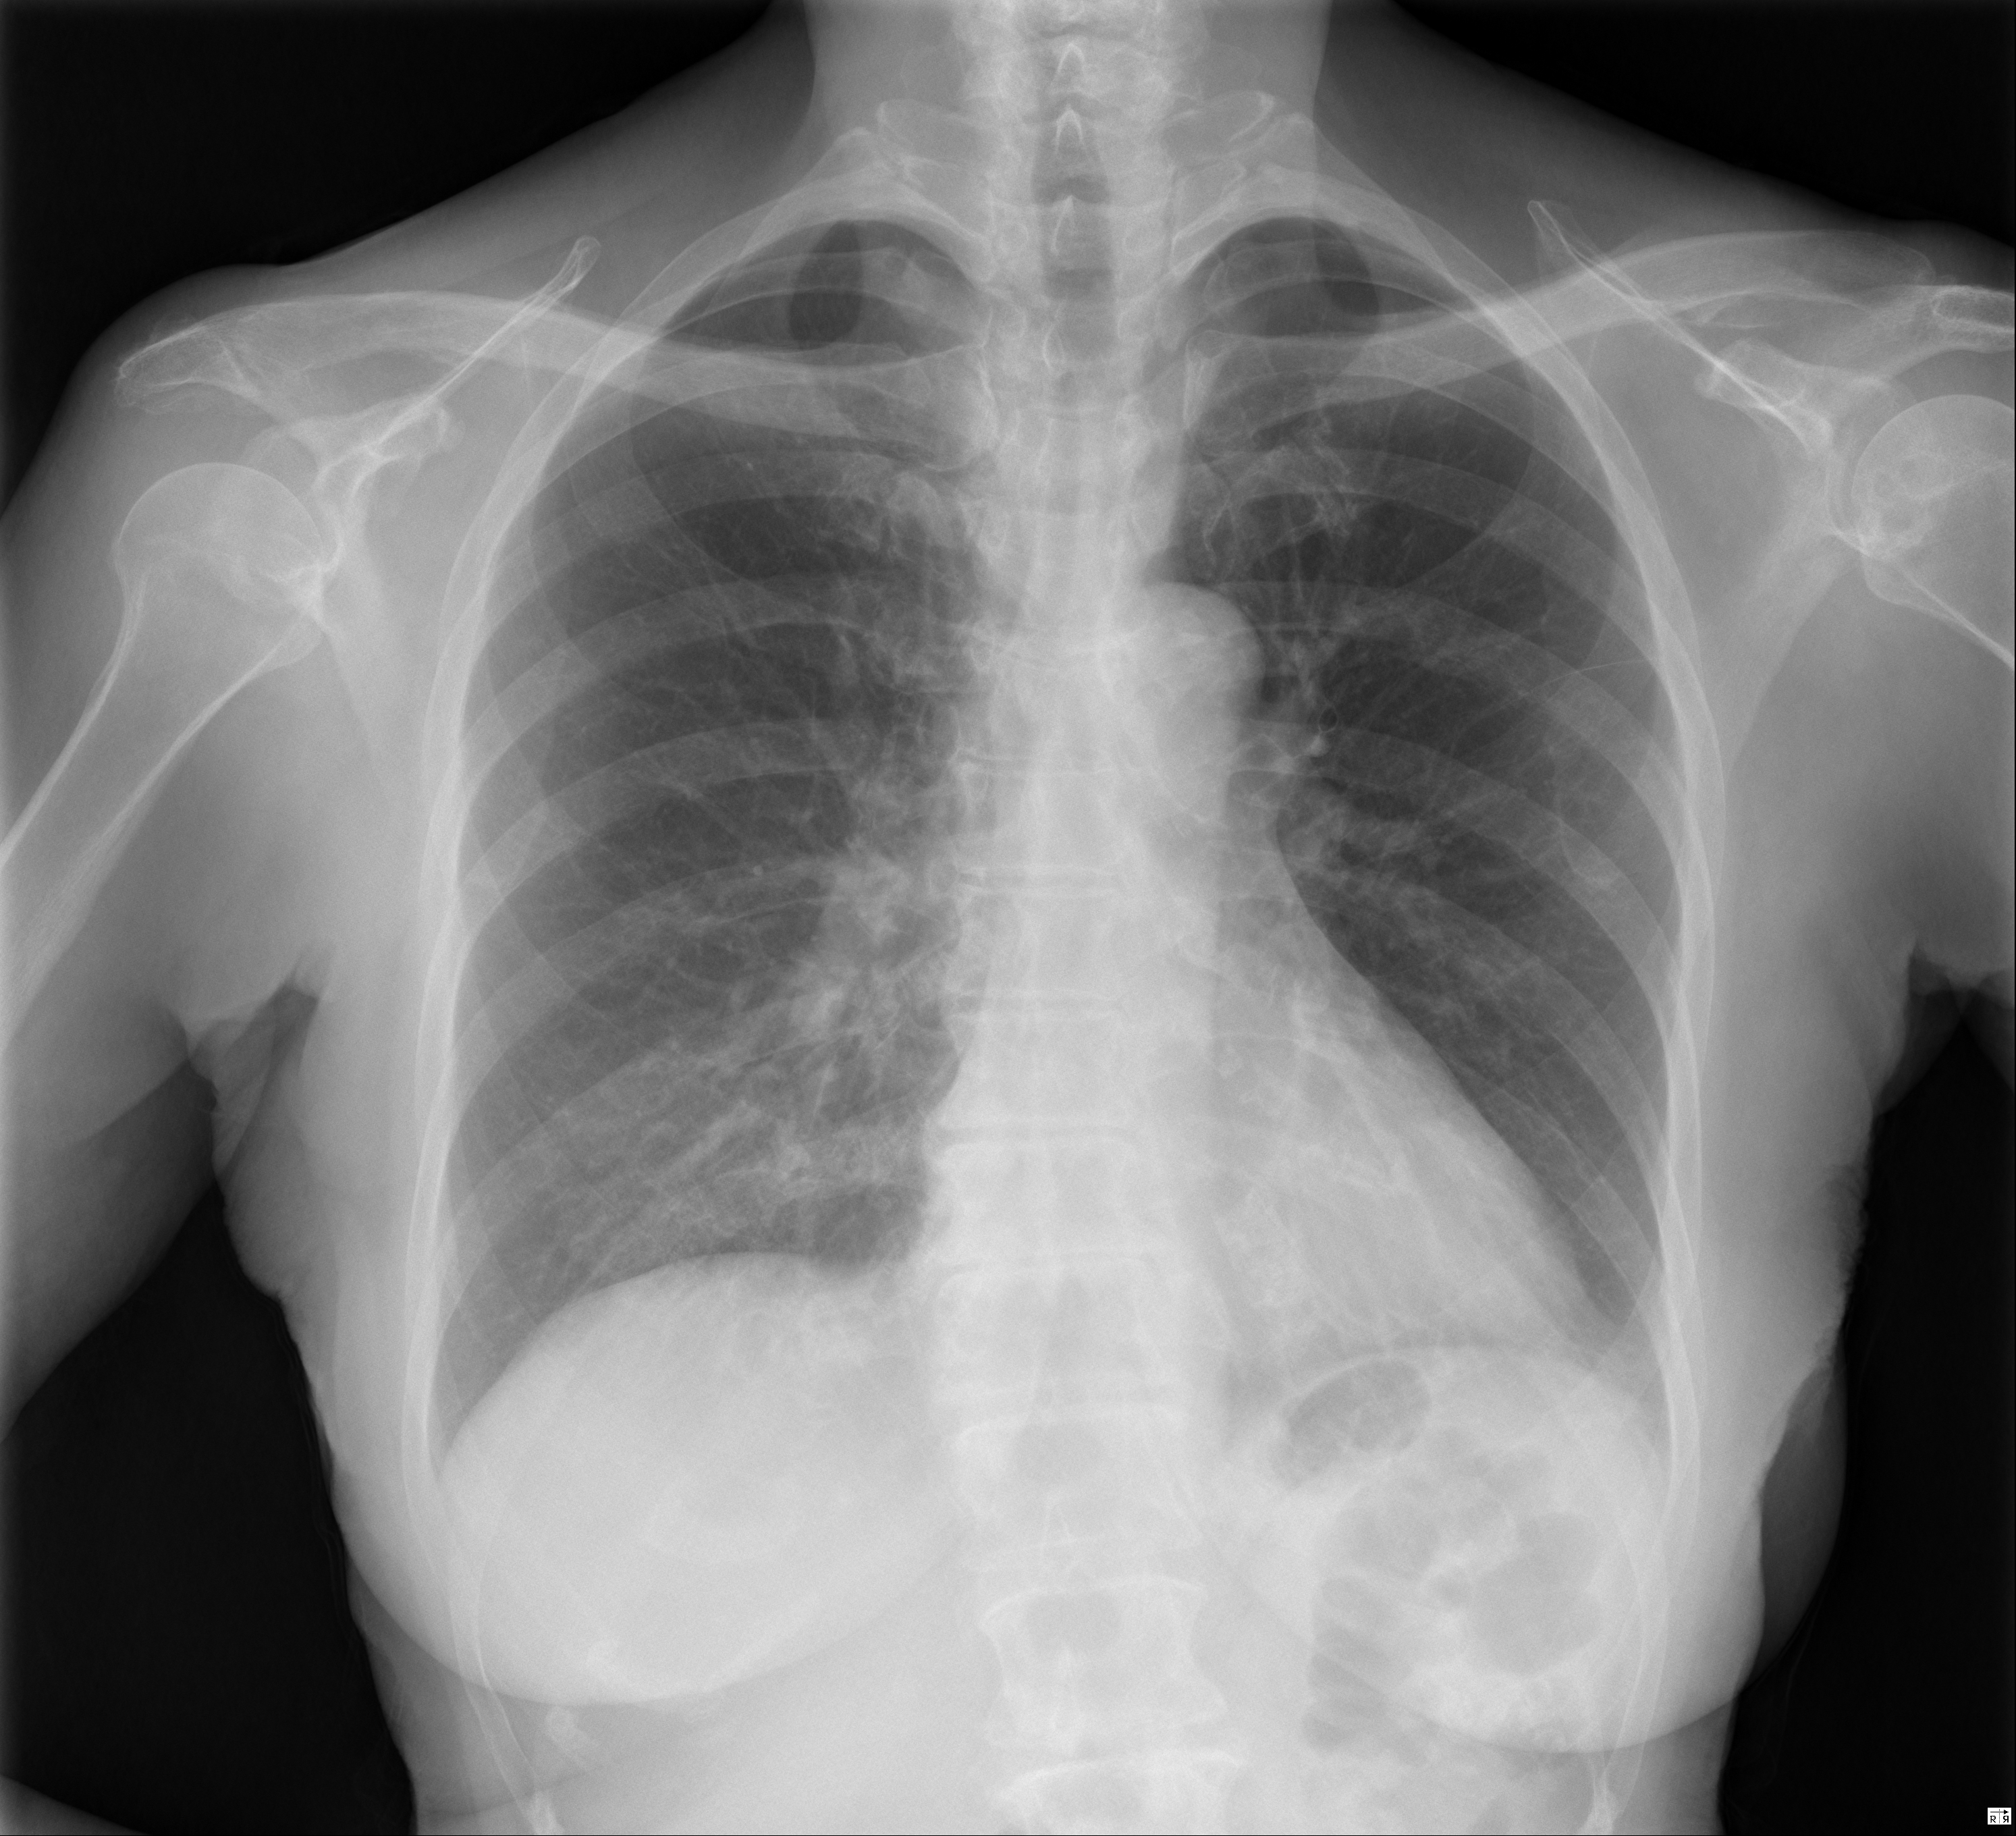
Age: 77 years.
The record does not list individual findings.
{
  "exam": "chest radiograph",
  "projection": "PA",
  "sex": "female",
  "covid19_swab": "positive (virus detected)"
}